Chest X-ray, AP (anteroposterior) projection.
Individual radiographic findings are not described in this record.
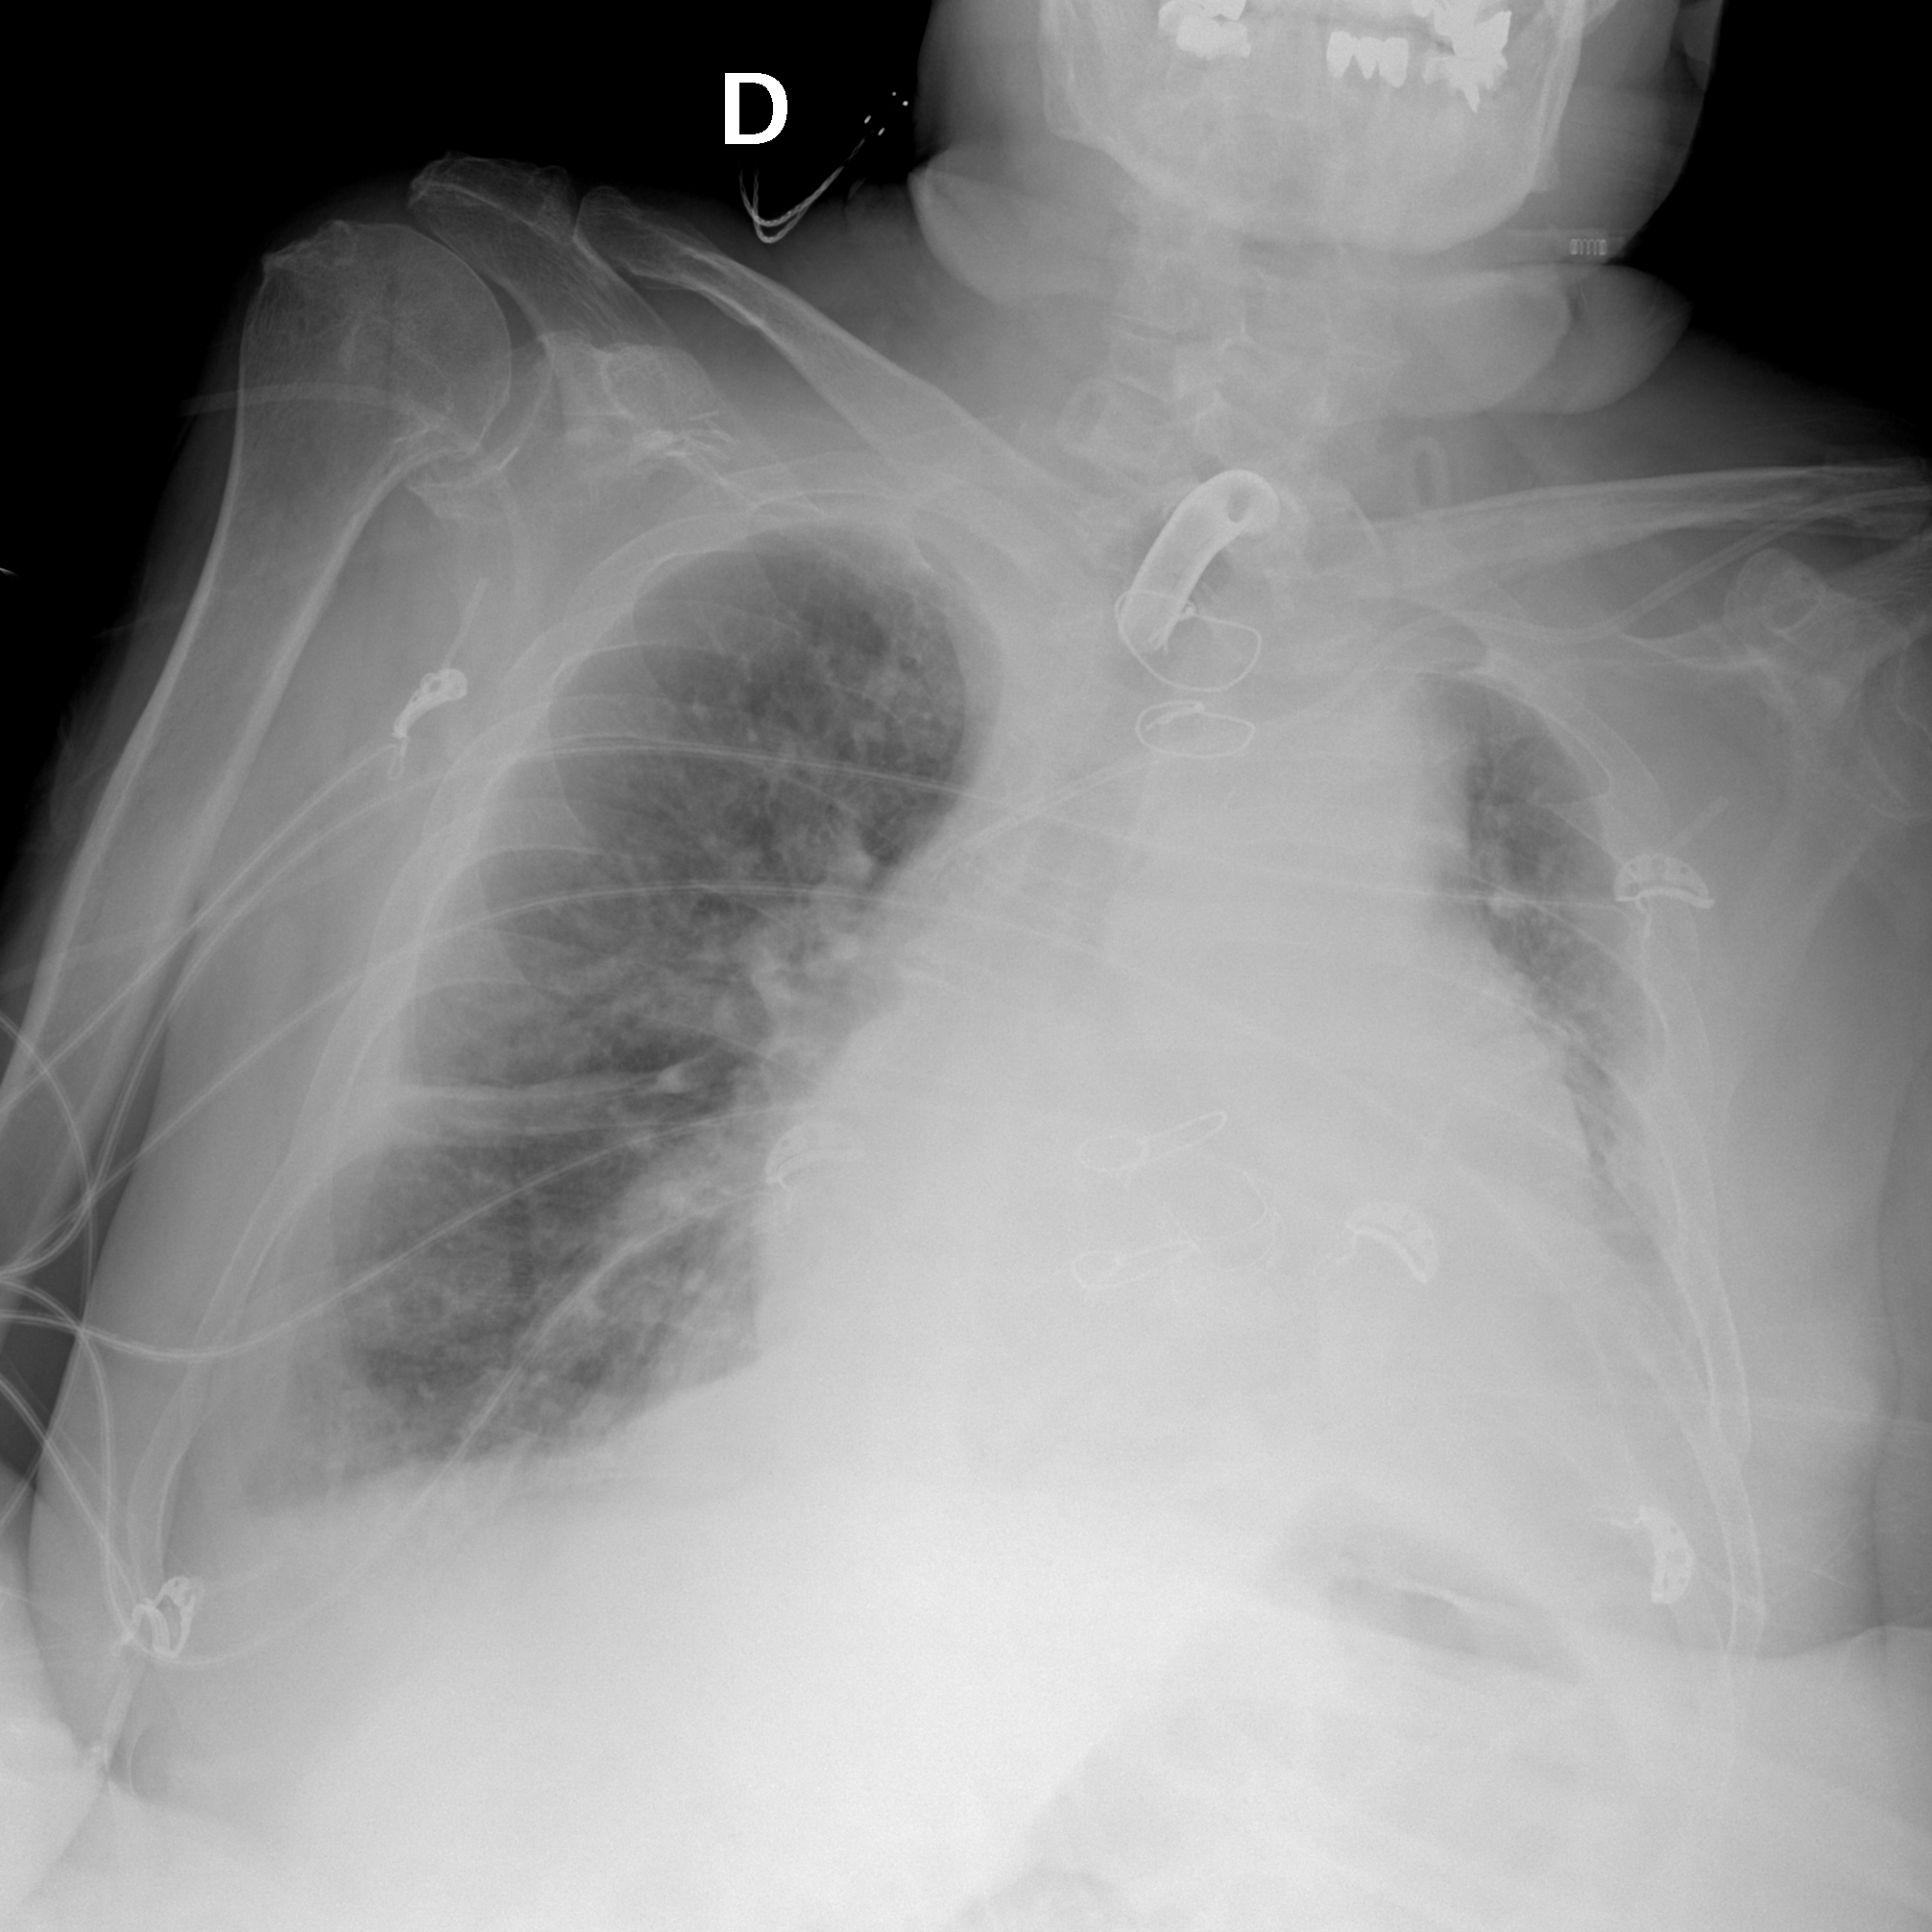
A nasopharyngeal swab did not detect SARS-CoV-2 in this patient.
At least one radiological finding was recorded.